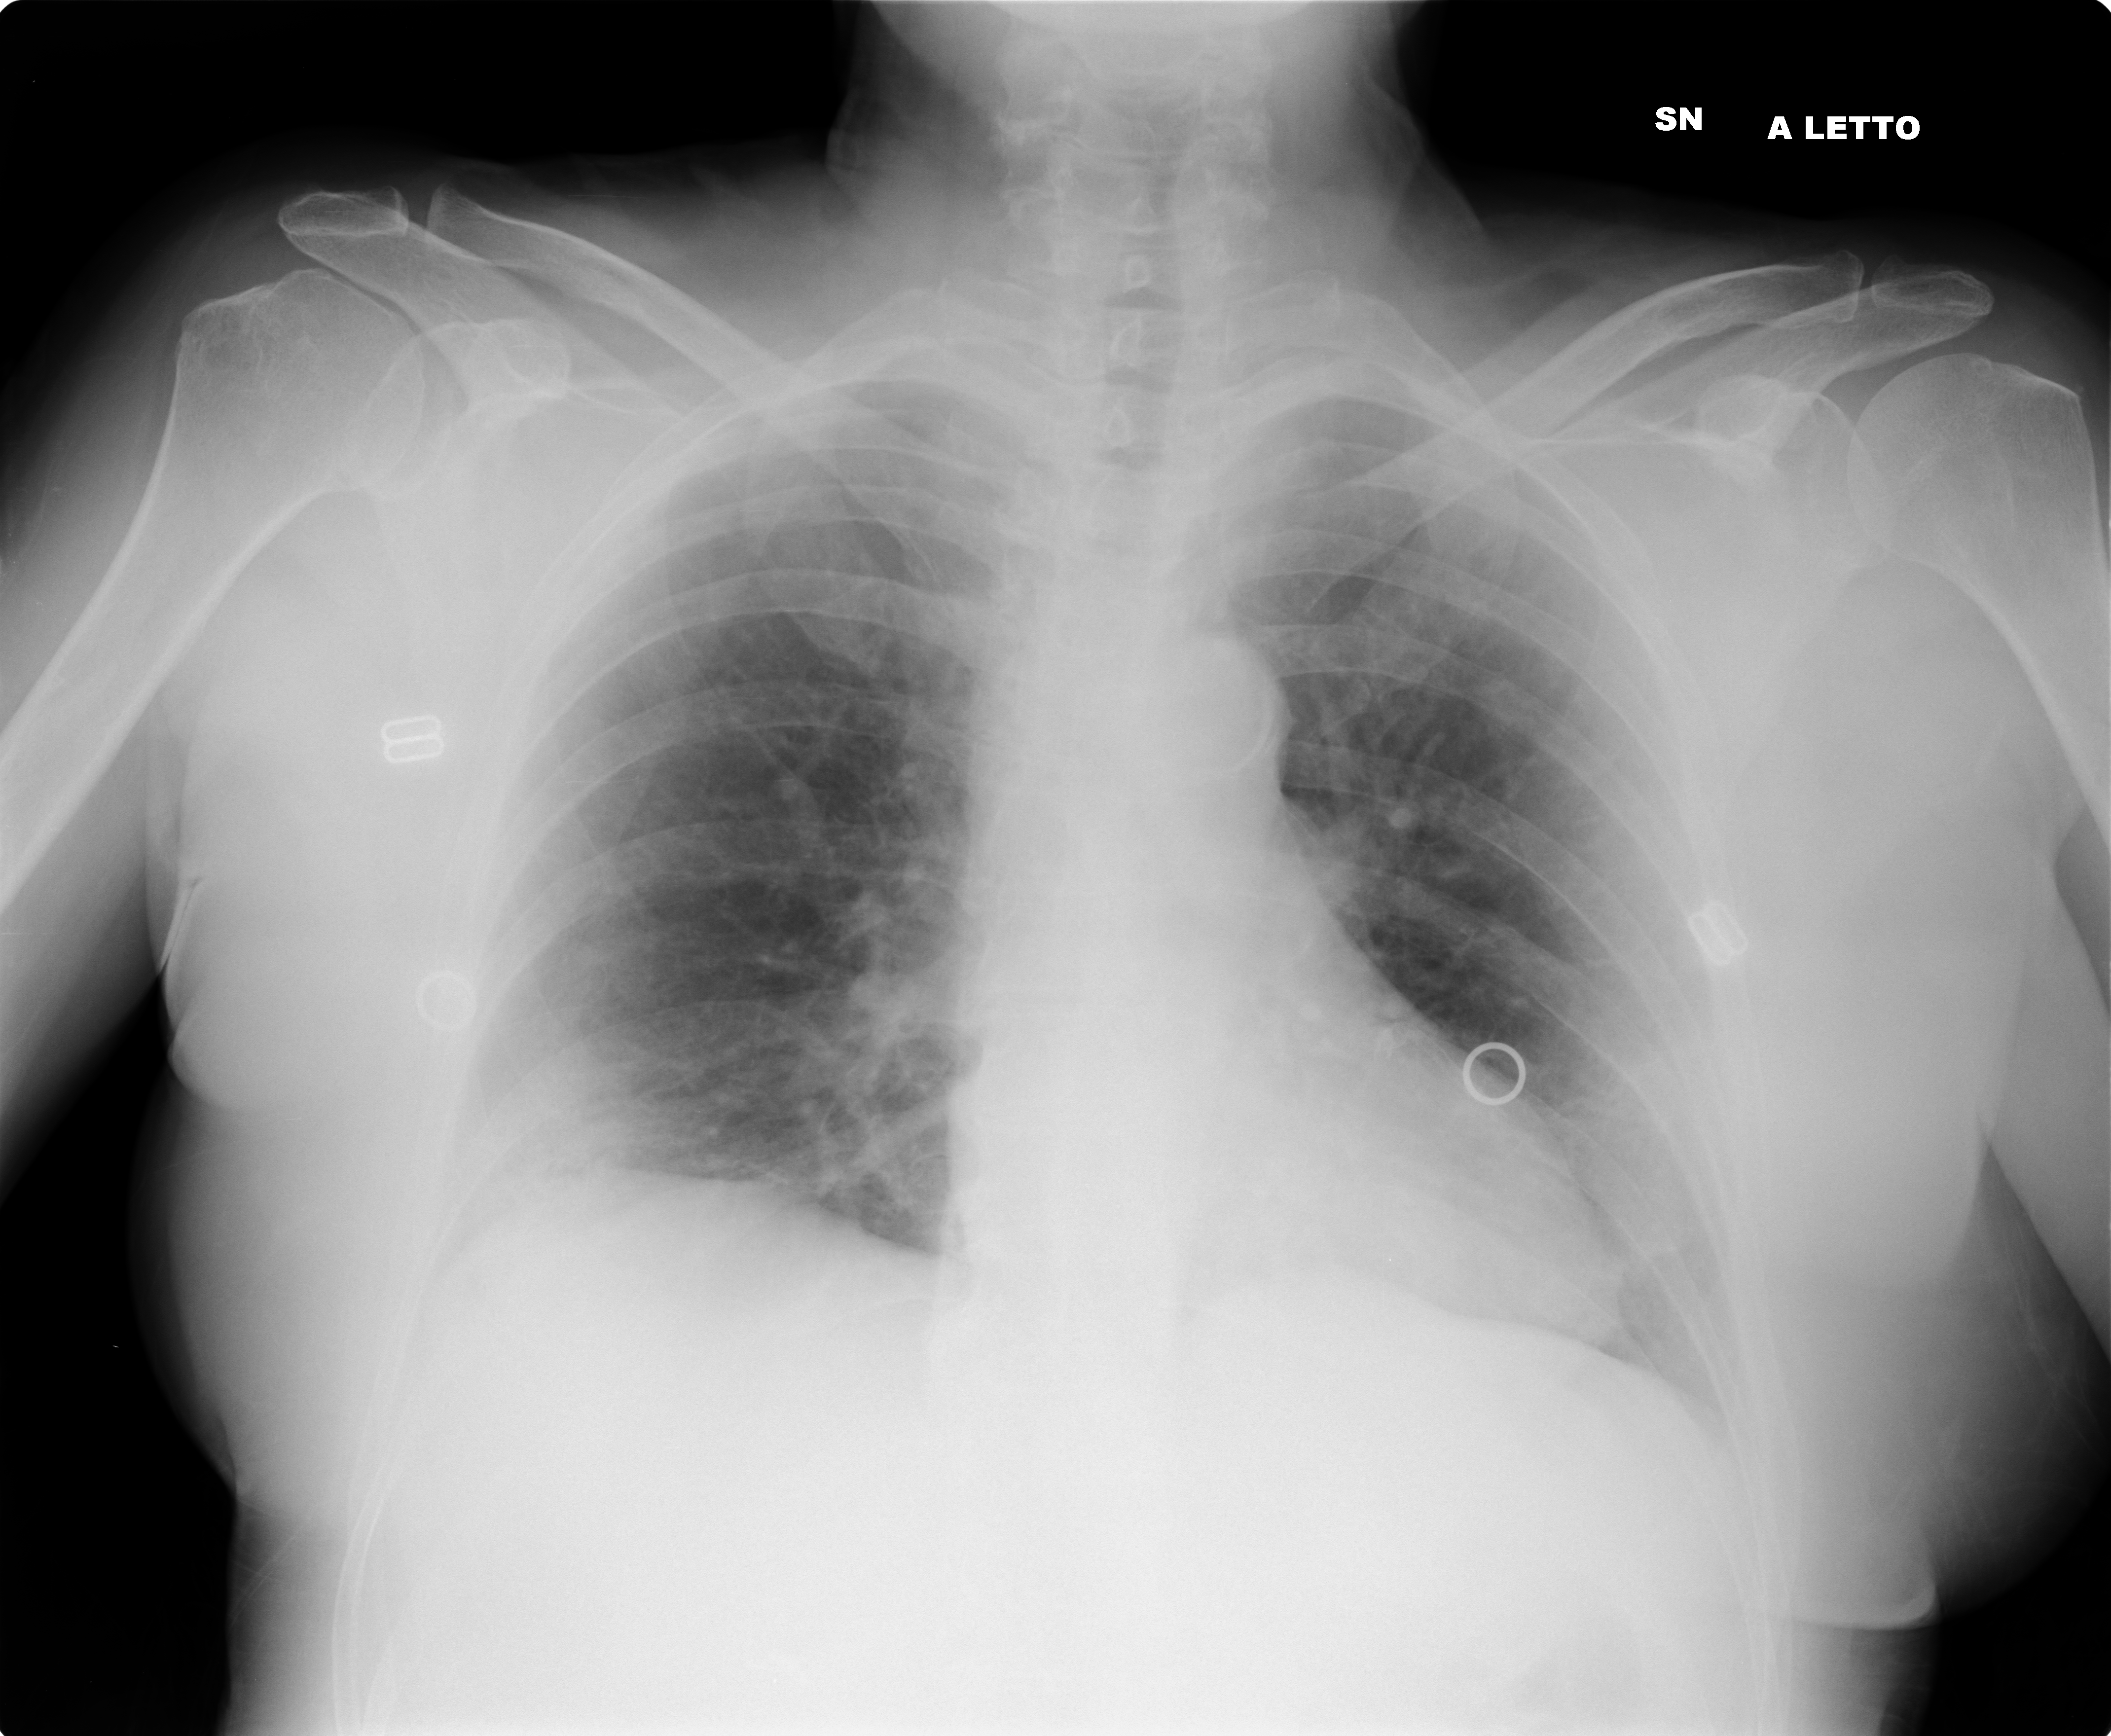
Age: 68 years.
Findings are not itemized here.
{
  "study": "chest radiograph",
  "patient_sex": "female",
  "radiologist_label": "radiological finding recorded",
  "sars_cov_2_swab": "positive (virus detected)"
}